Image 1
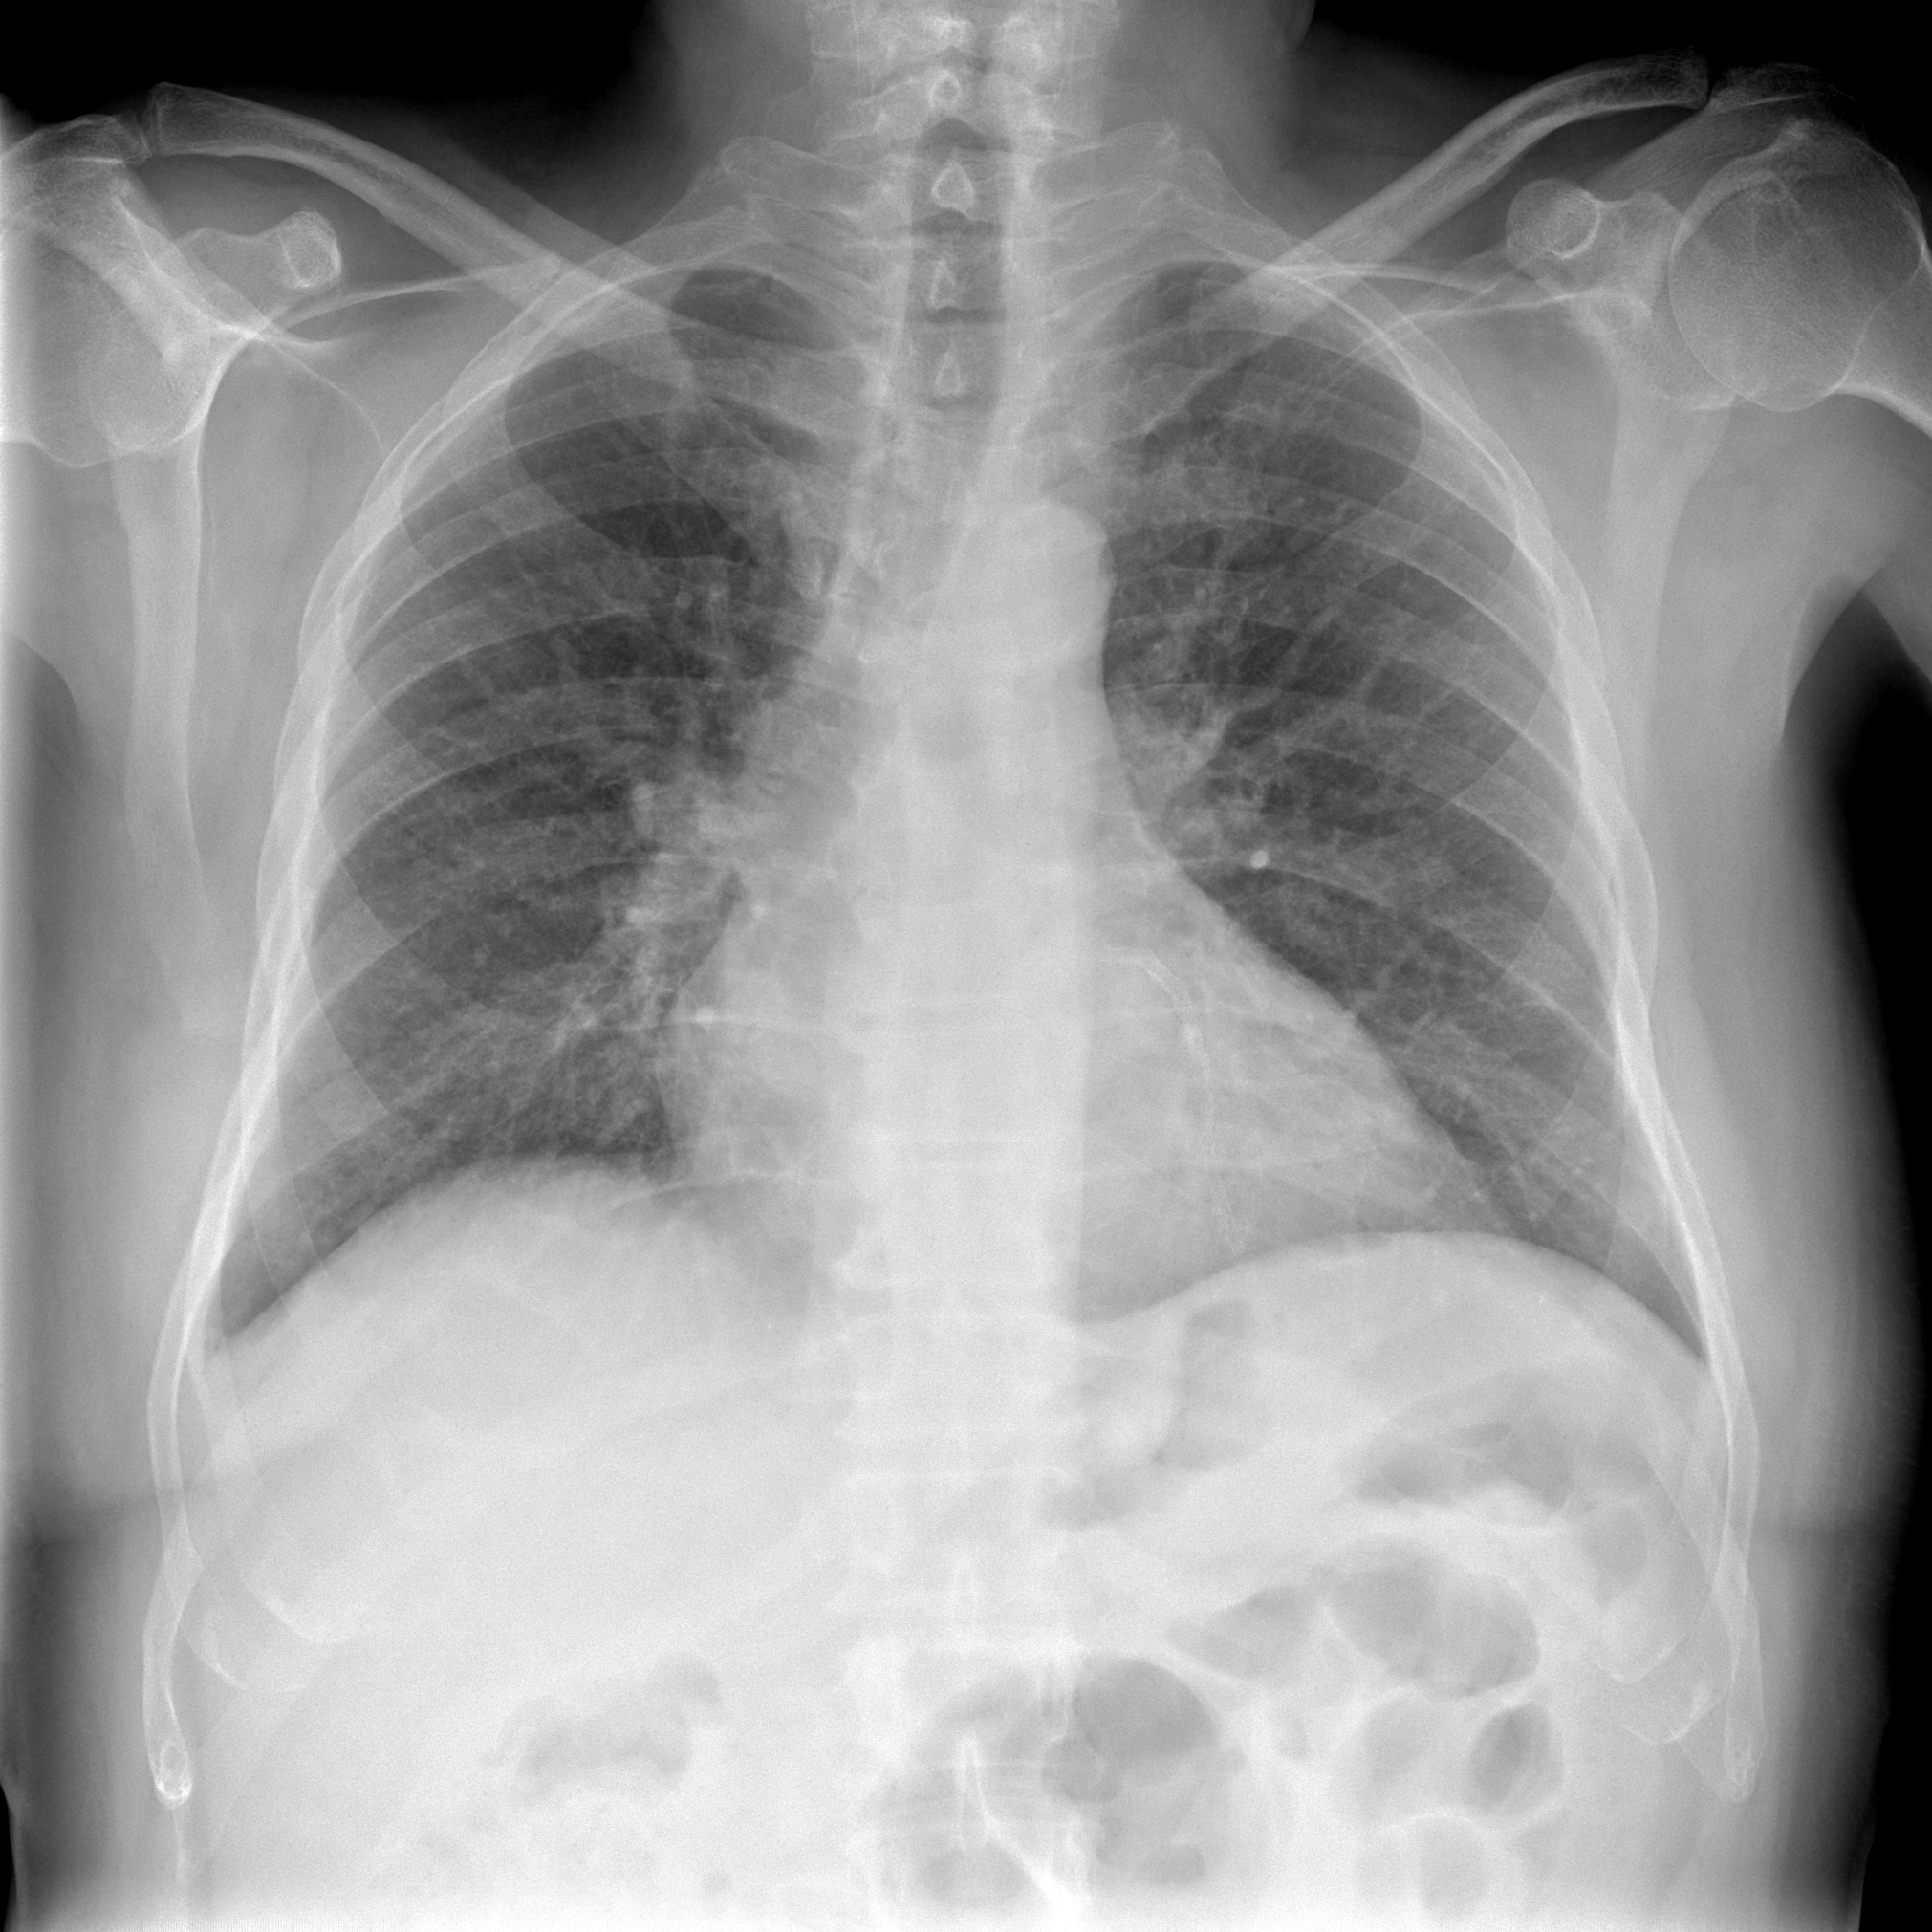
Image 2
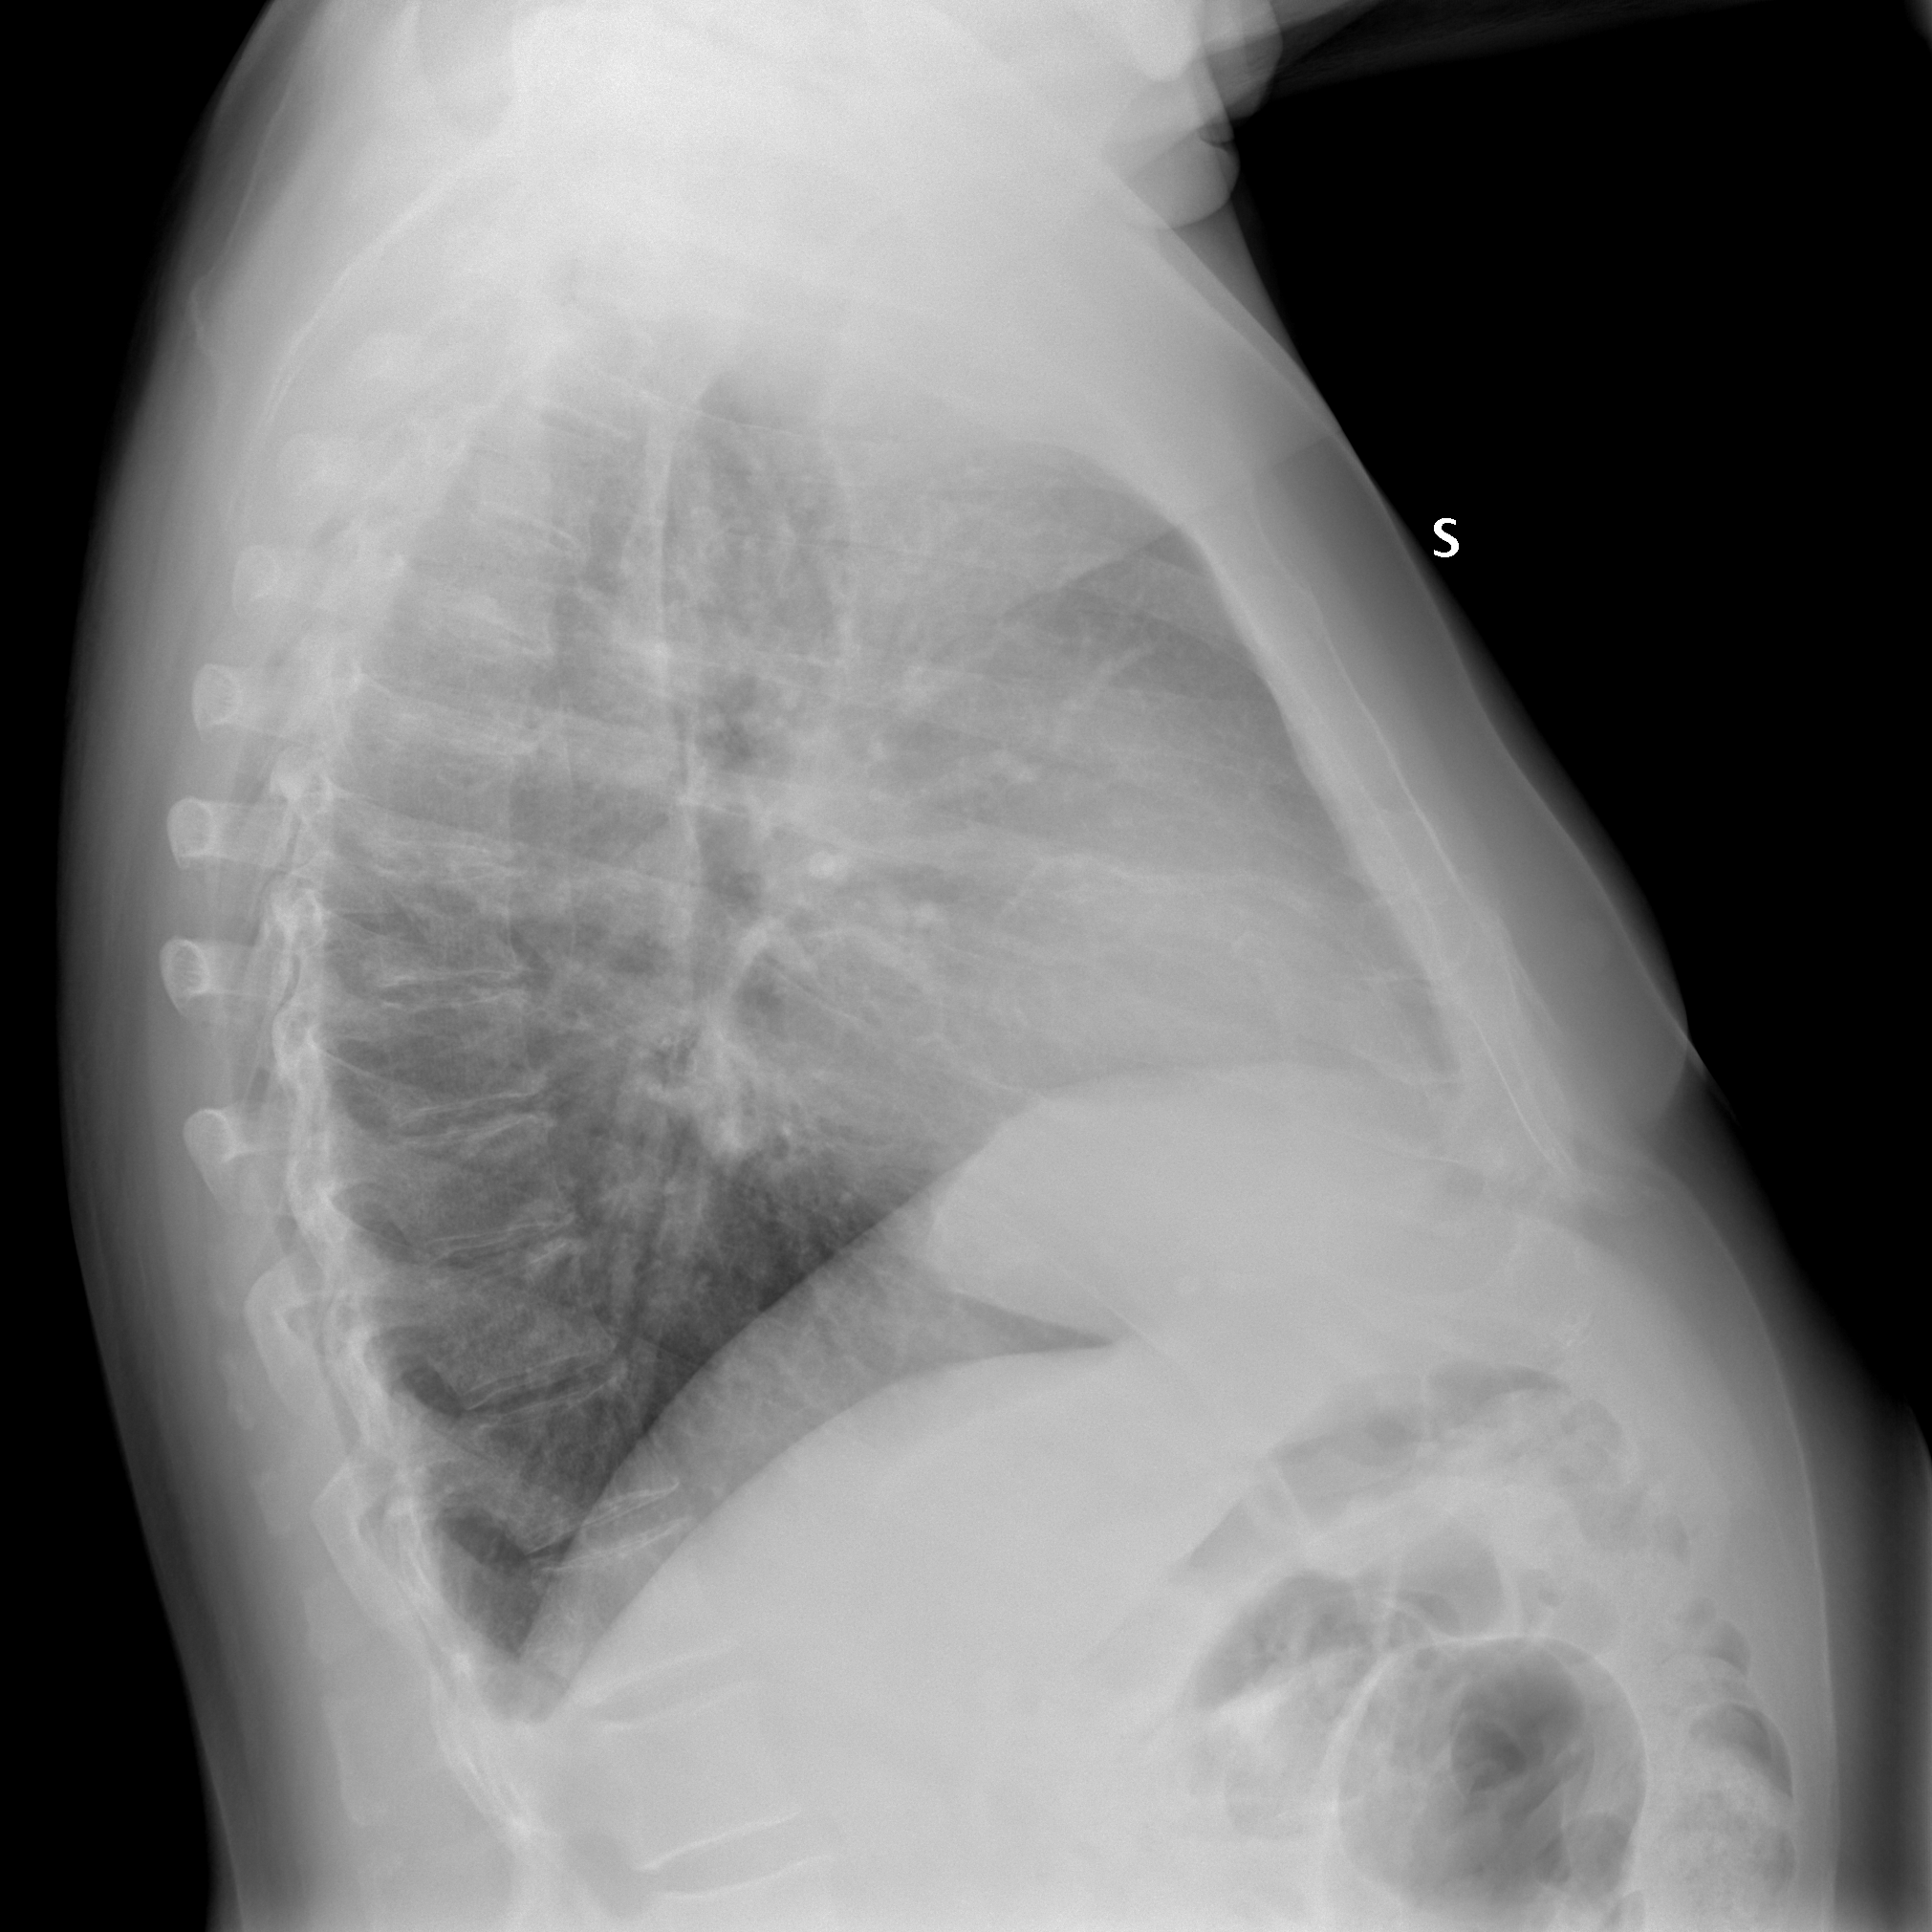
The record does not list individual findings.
{"study": "chest radiograph", "view": "PA (Image 1), lateral (Image 2)", "sars_cov_2_swab": "negative", "finding_label": "no apparent lung abnormality"}